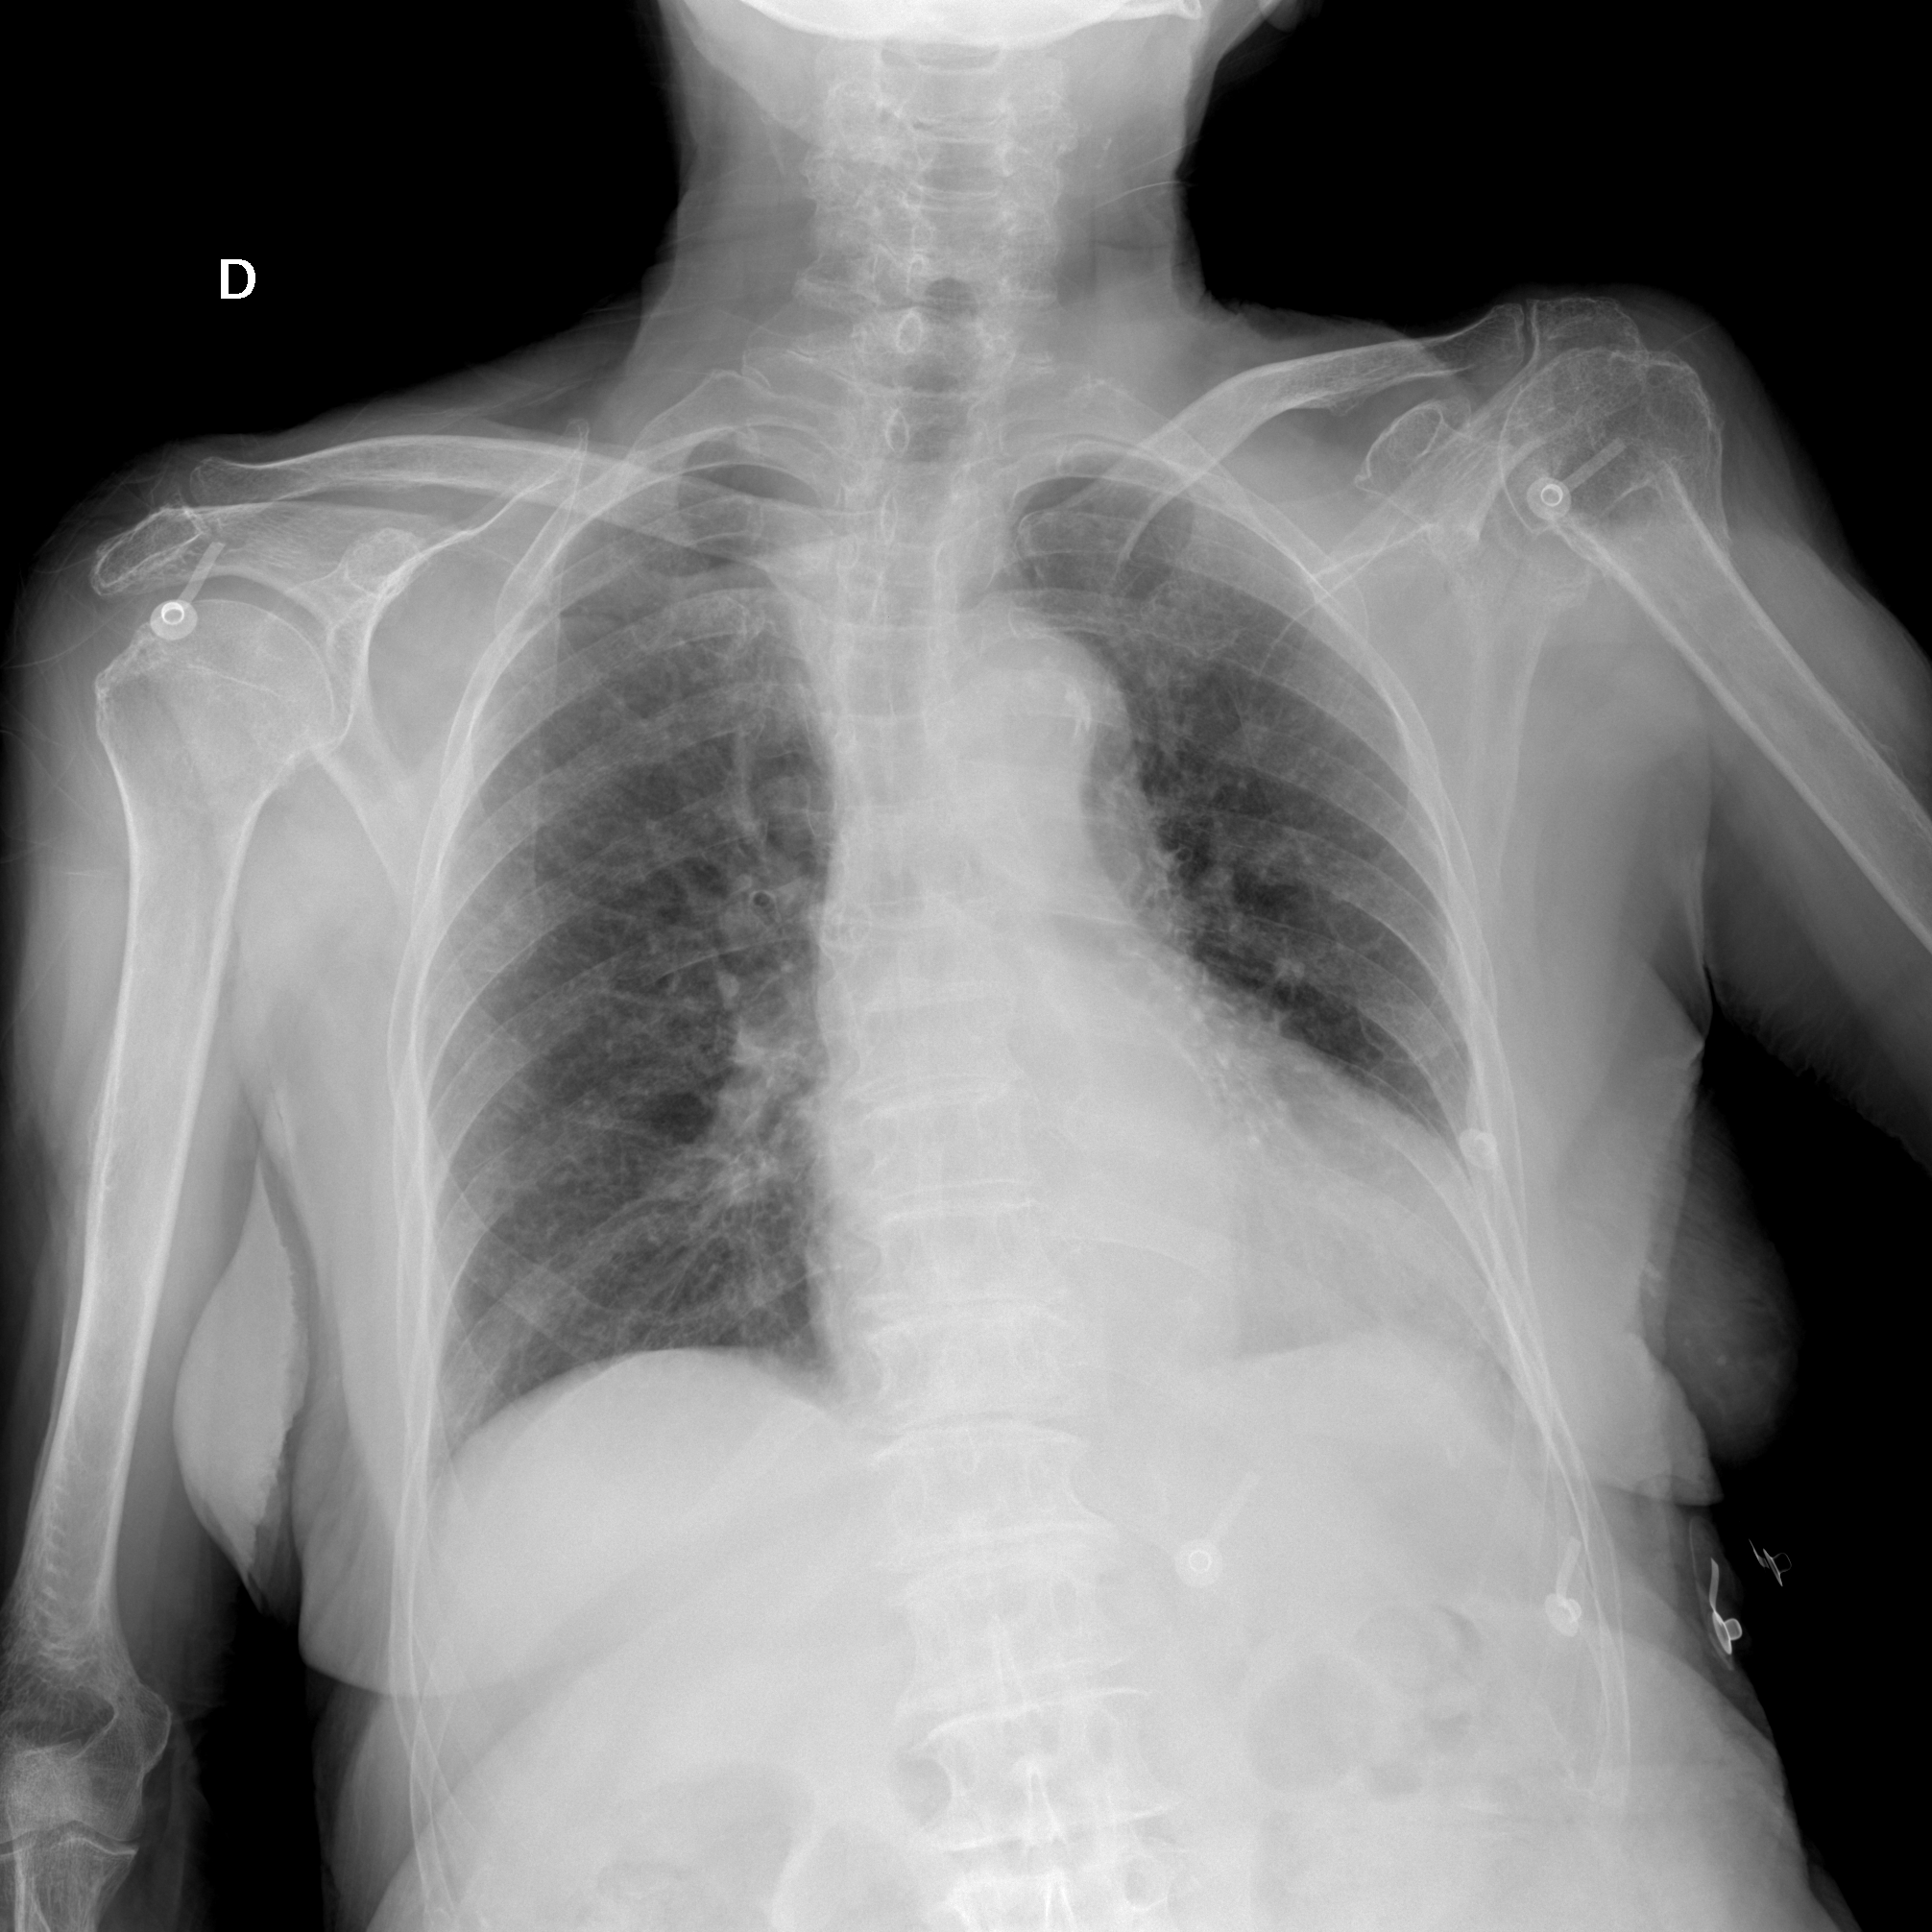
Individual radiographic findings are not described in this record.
Chest radiograph, AP (anteroposterior) view.
COVID-19 swab result:
Negative (virus not detected).
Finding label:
No apparent lung abnormality.